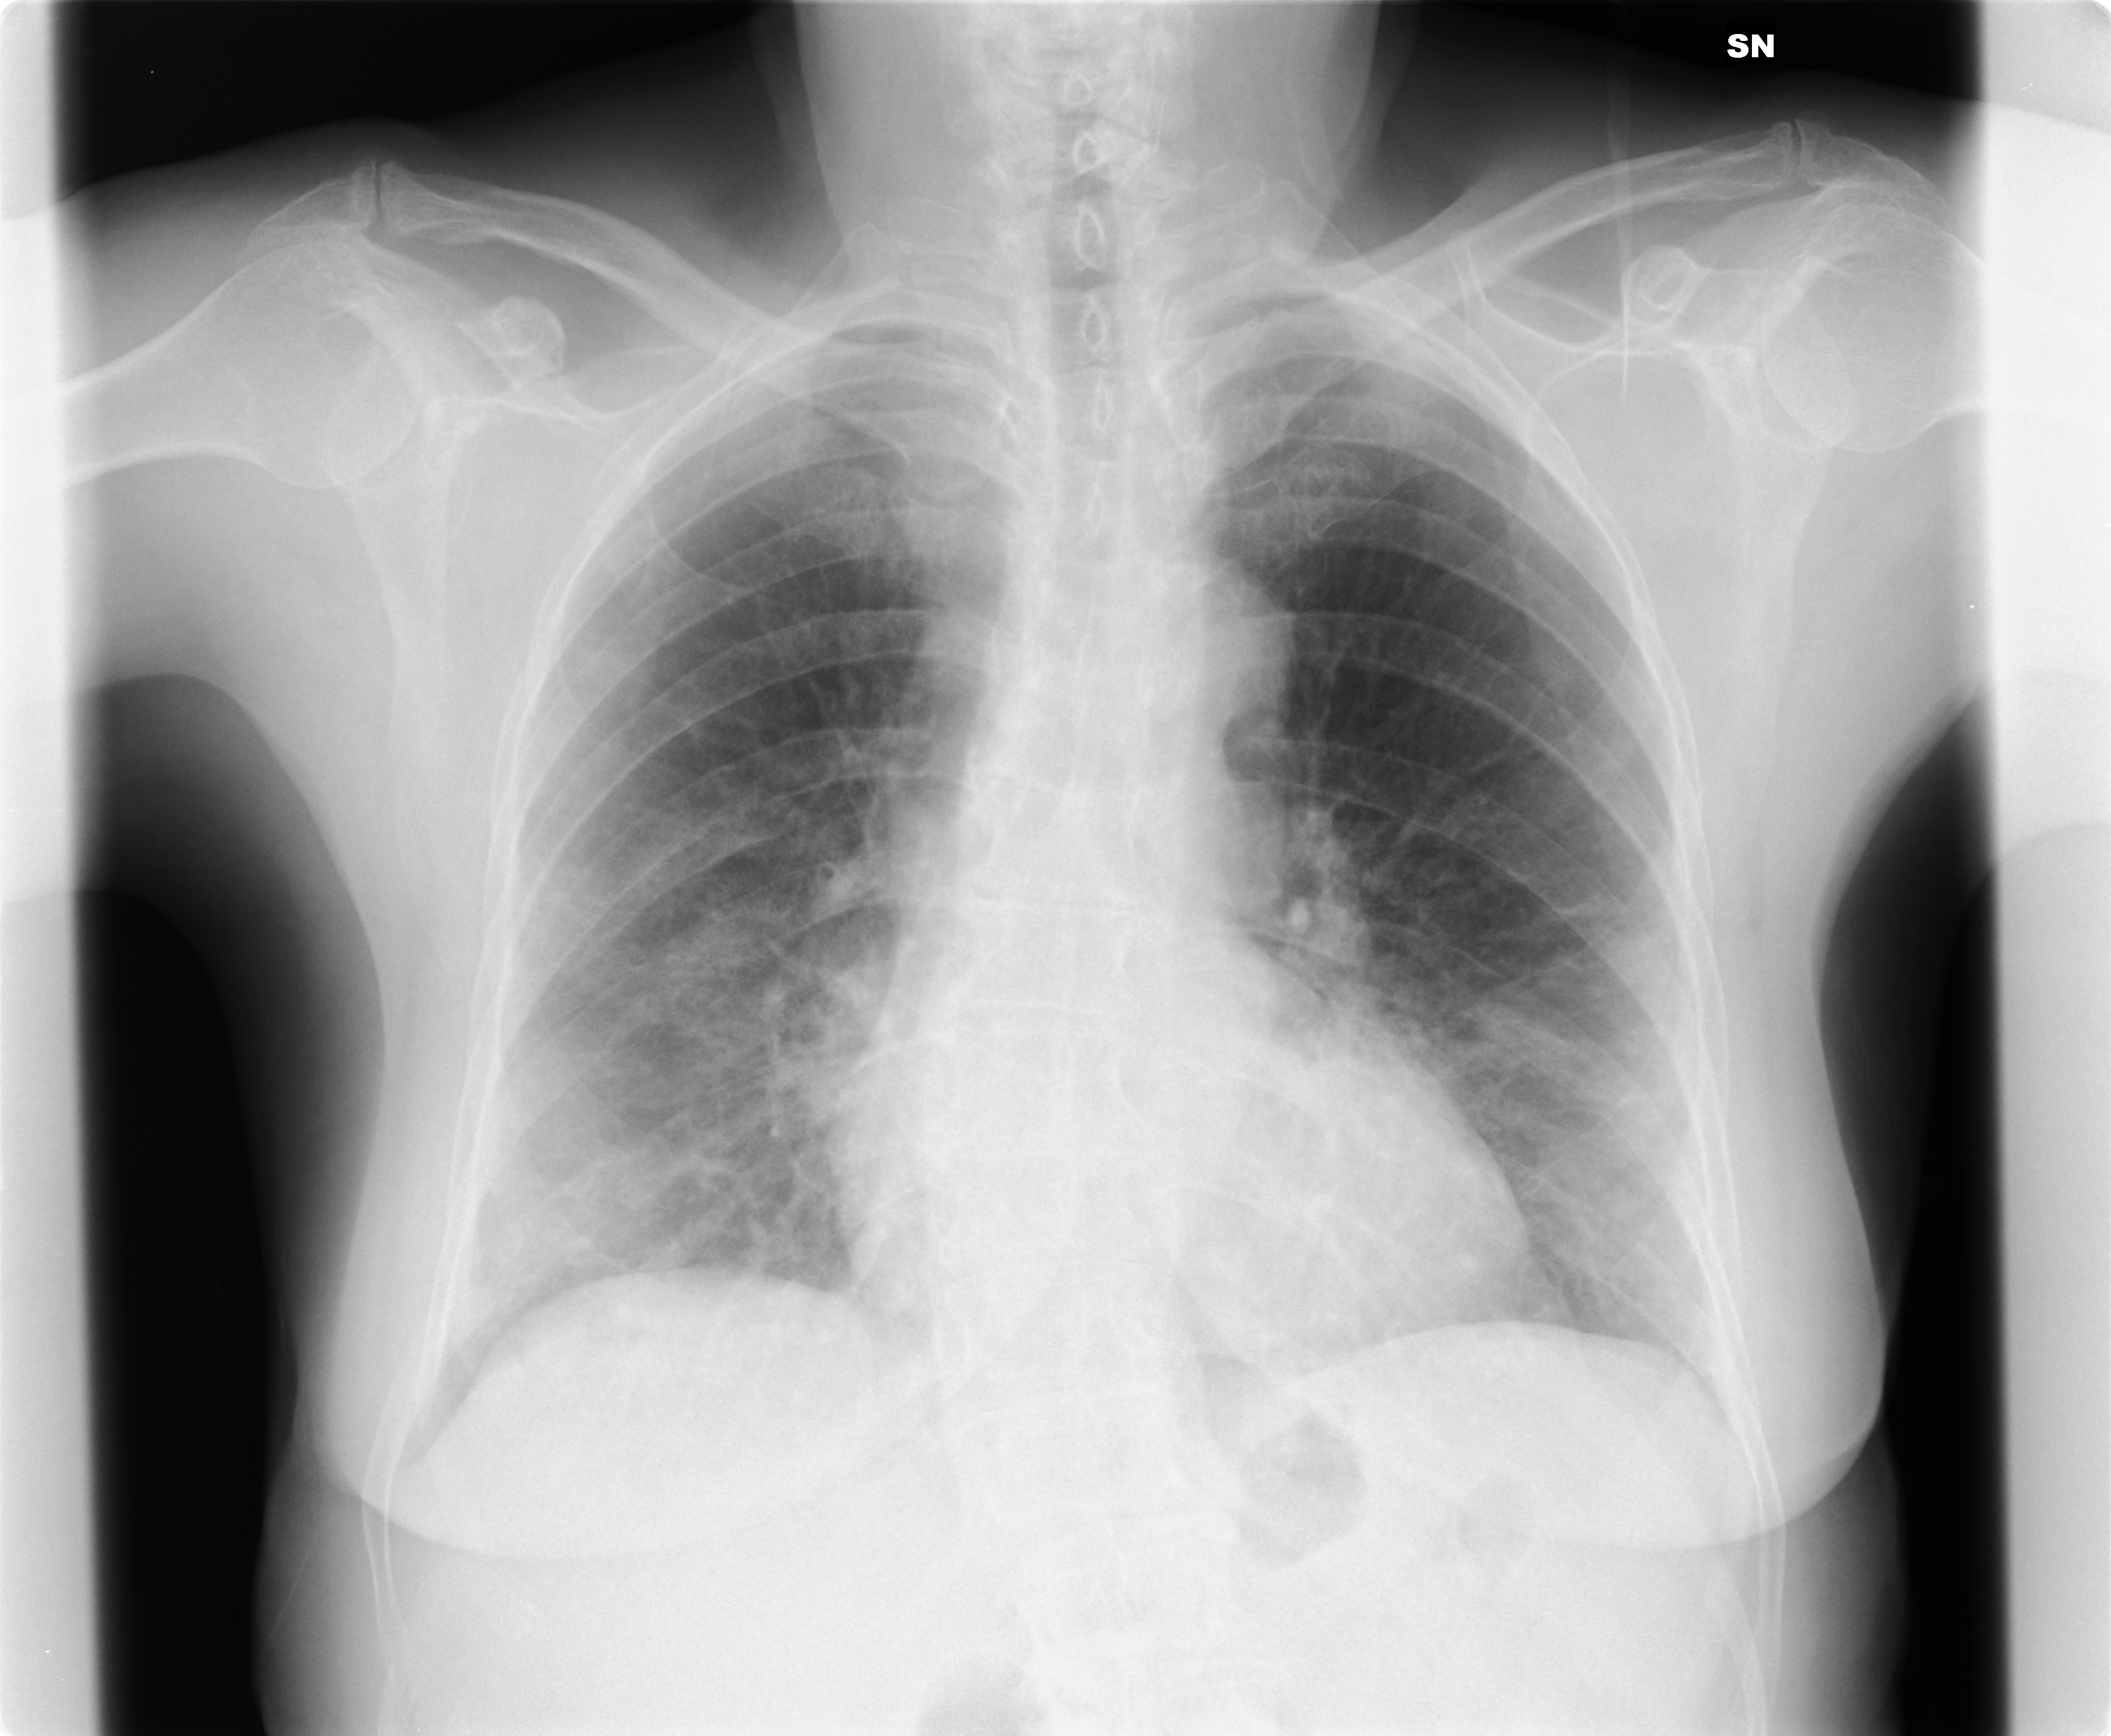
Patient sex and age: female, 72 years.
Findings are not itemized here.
Chest X-ray.
The patient's COVID-19 swab test came back positive.
Radiologists recorded an abnormal finding.